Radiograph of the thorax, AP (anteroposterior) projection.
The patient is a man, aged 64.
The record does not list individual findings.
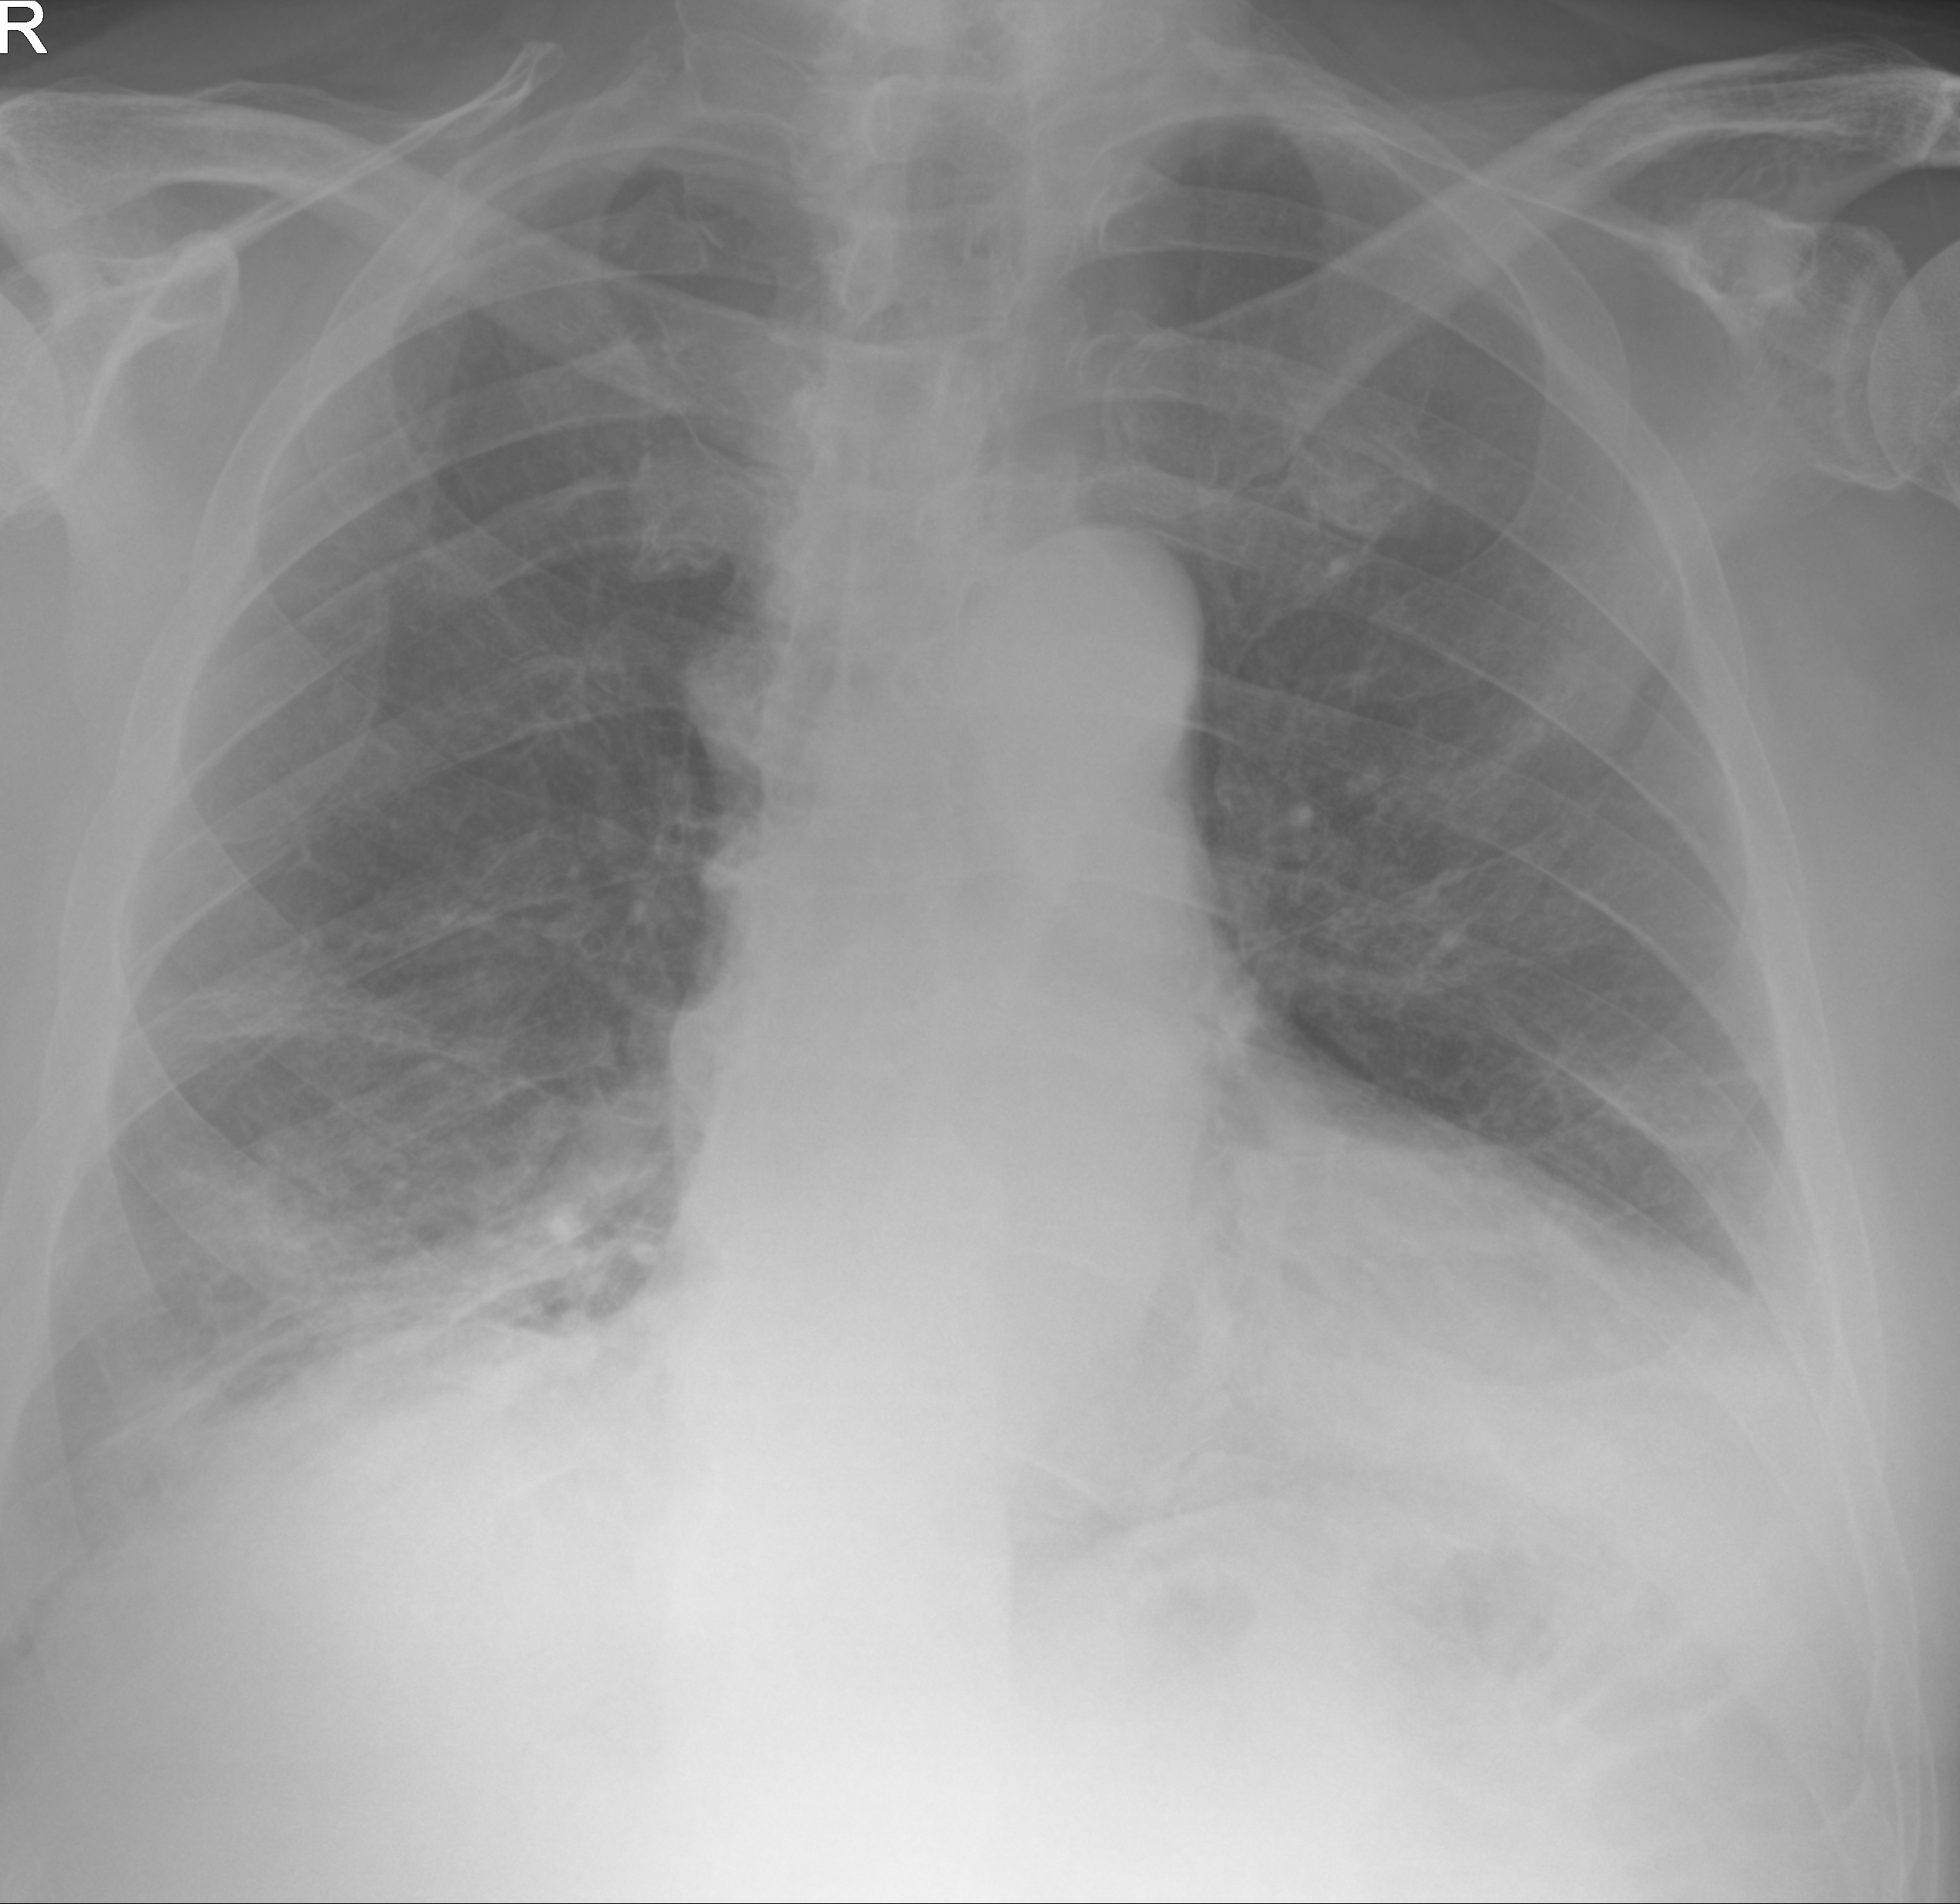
Laboratory testing of a nasopharyngeal swab was positive for SARS-CoV-2.